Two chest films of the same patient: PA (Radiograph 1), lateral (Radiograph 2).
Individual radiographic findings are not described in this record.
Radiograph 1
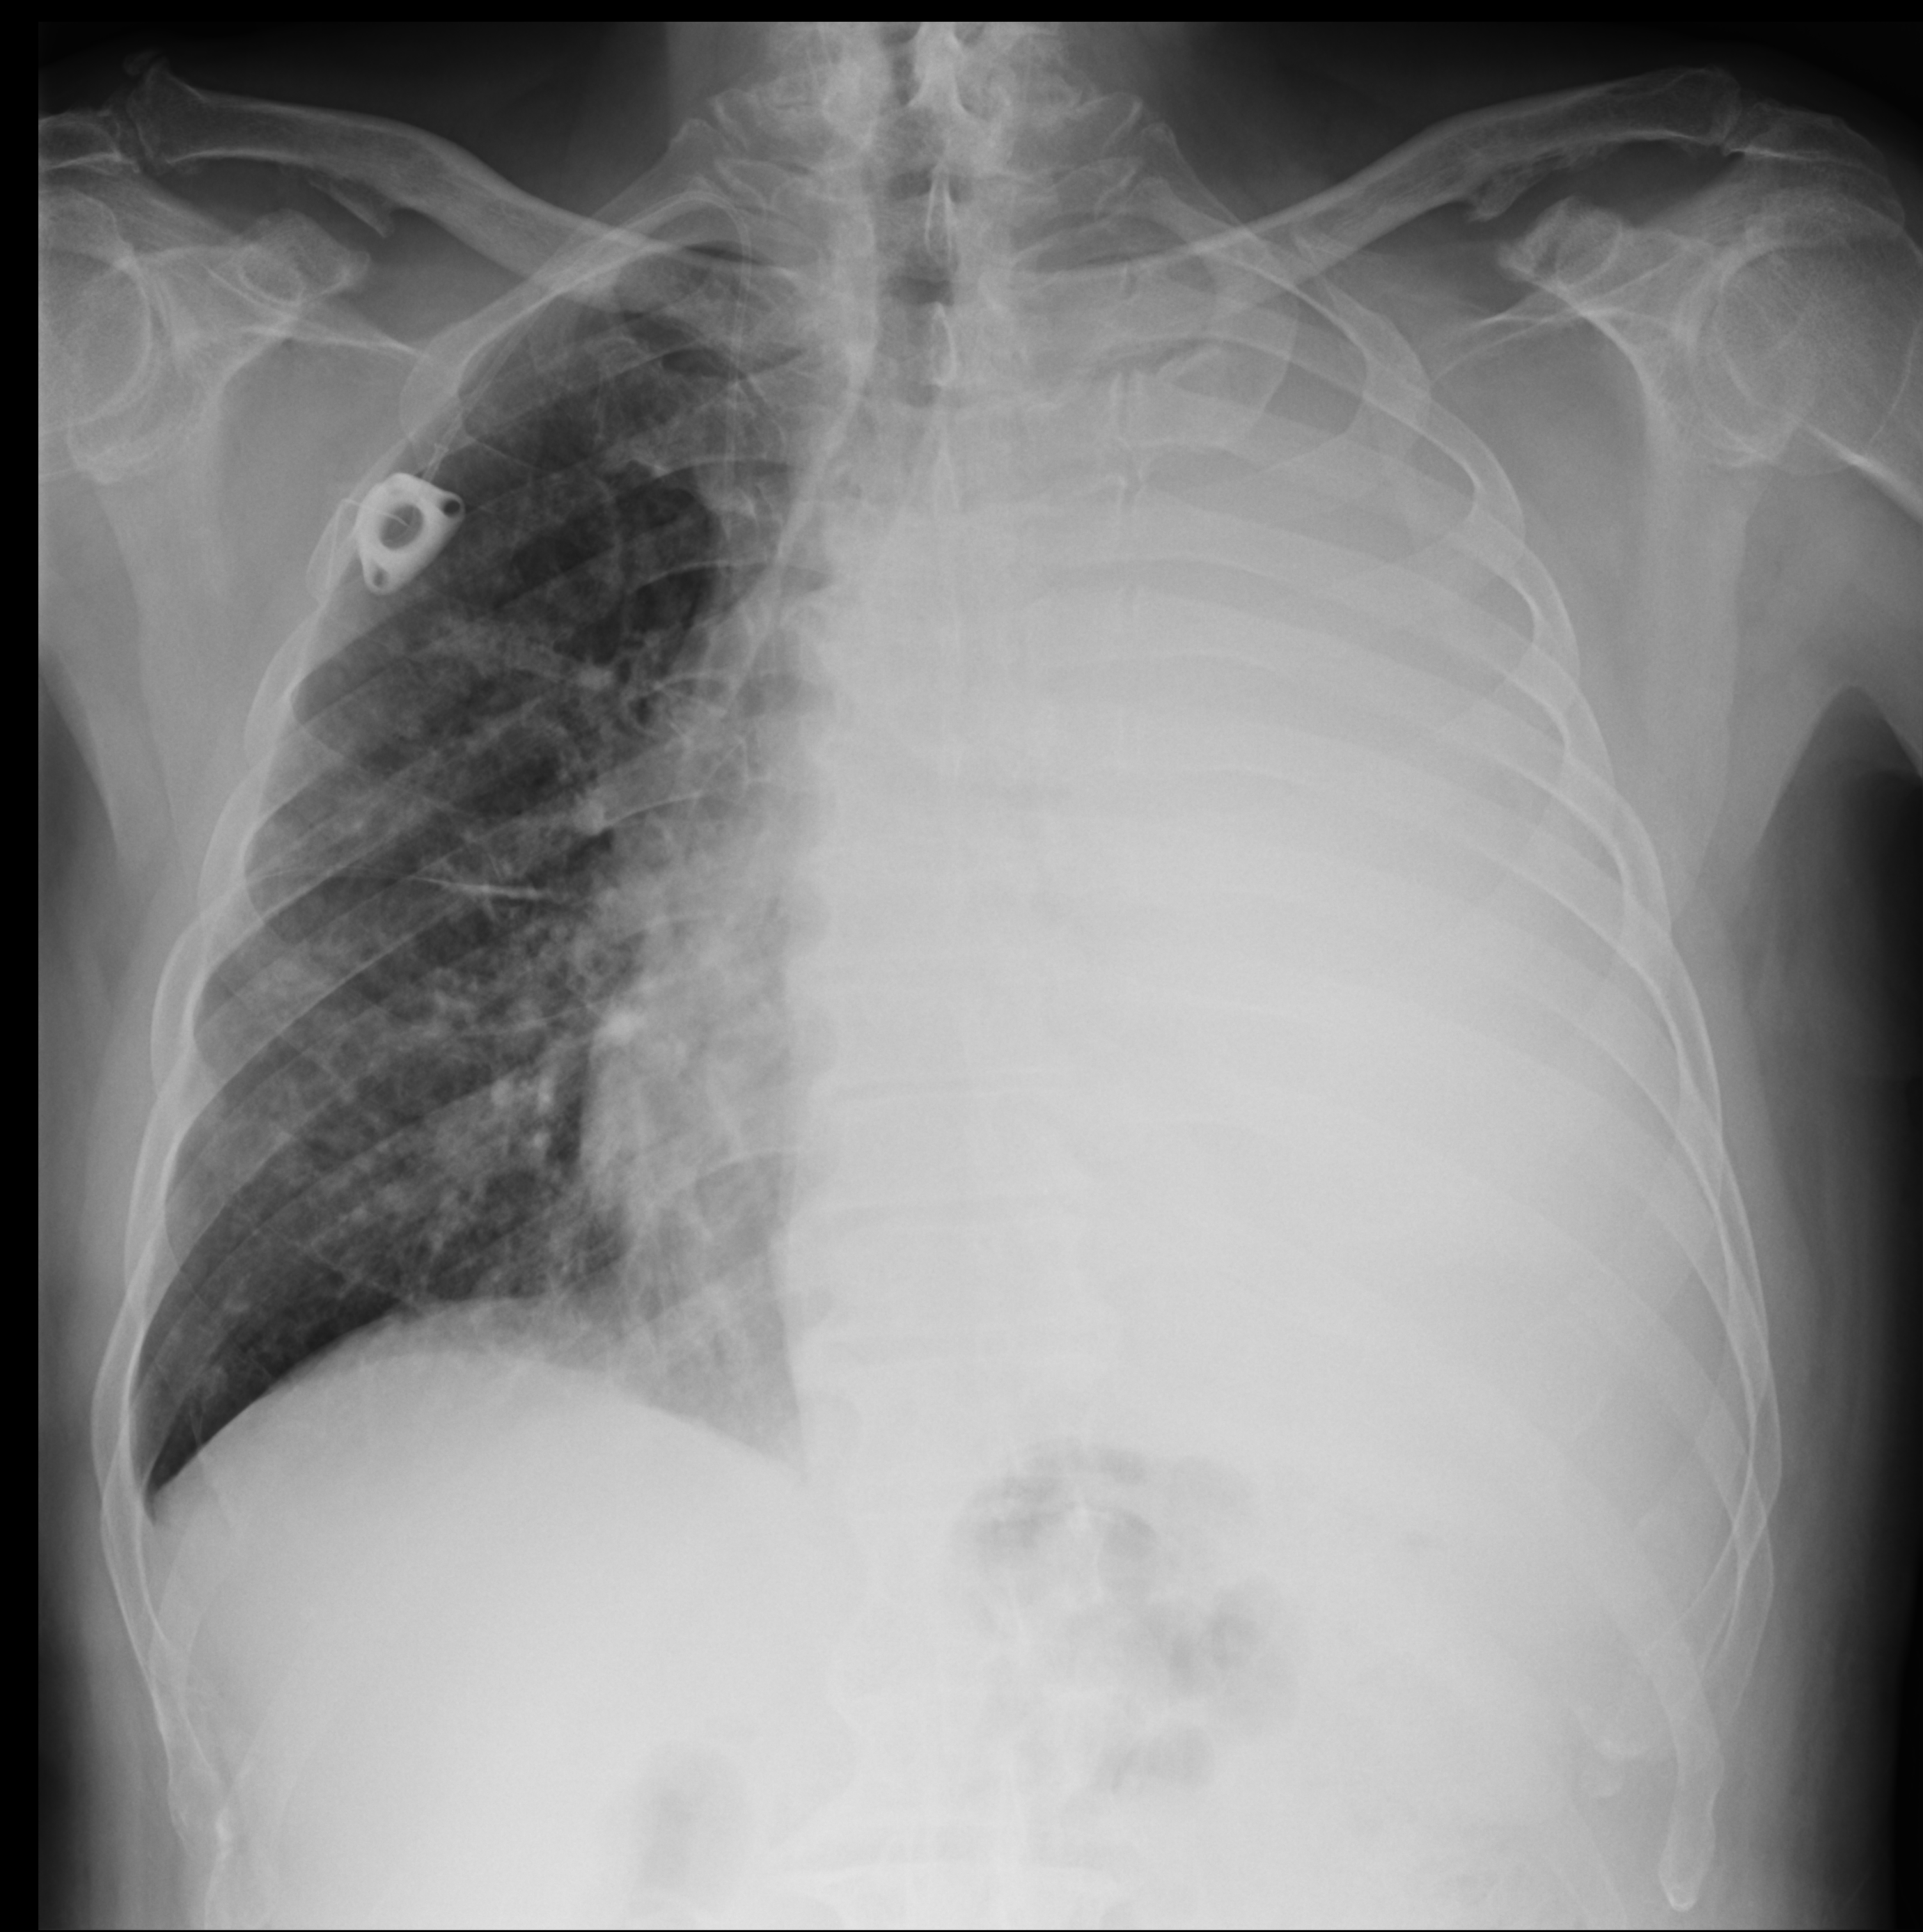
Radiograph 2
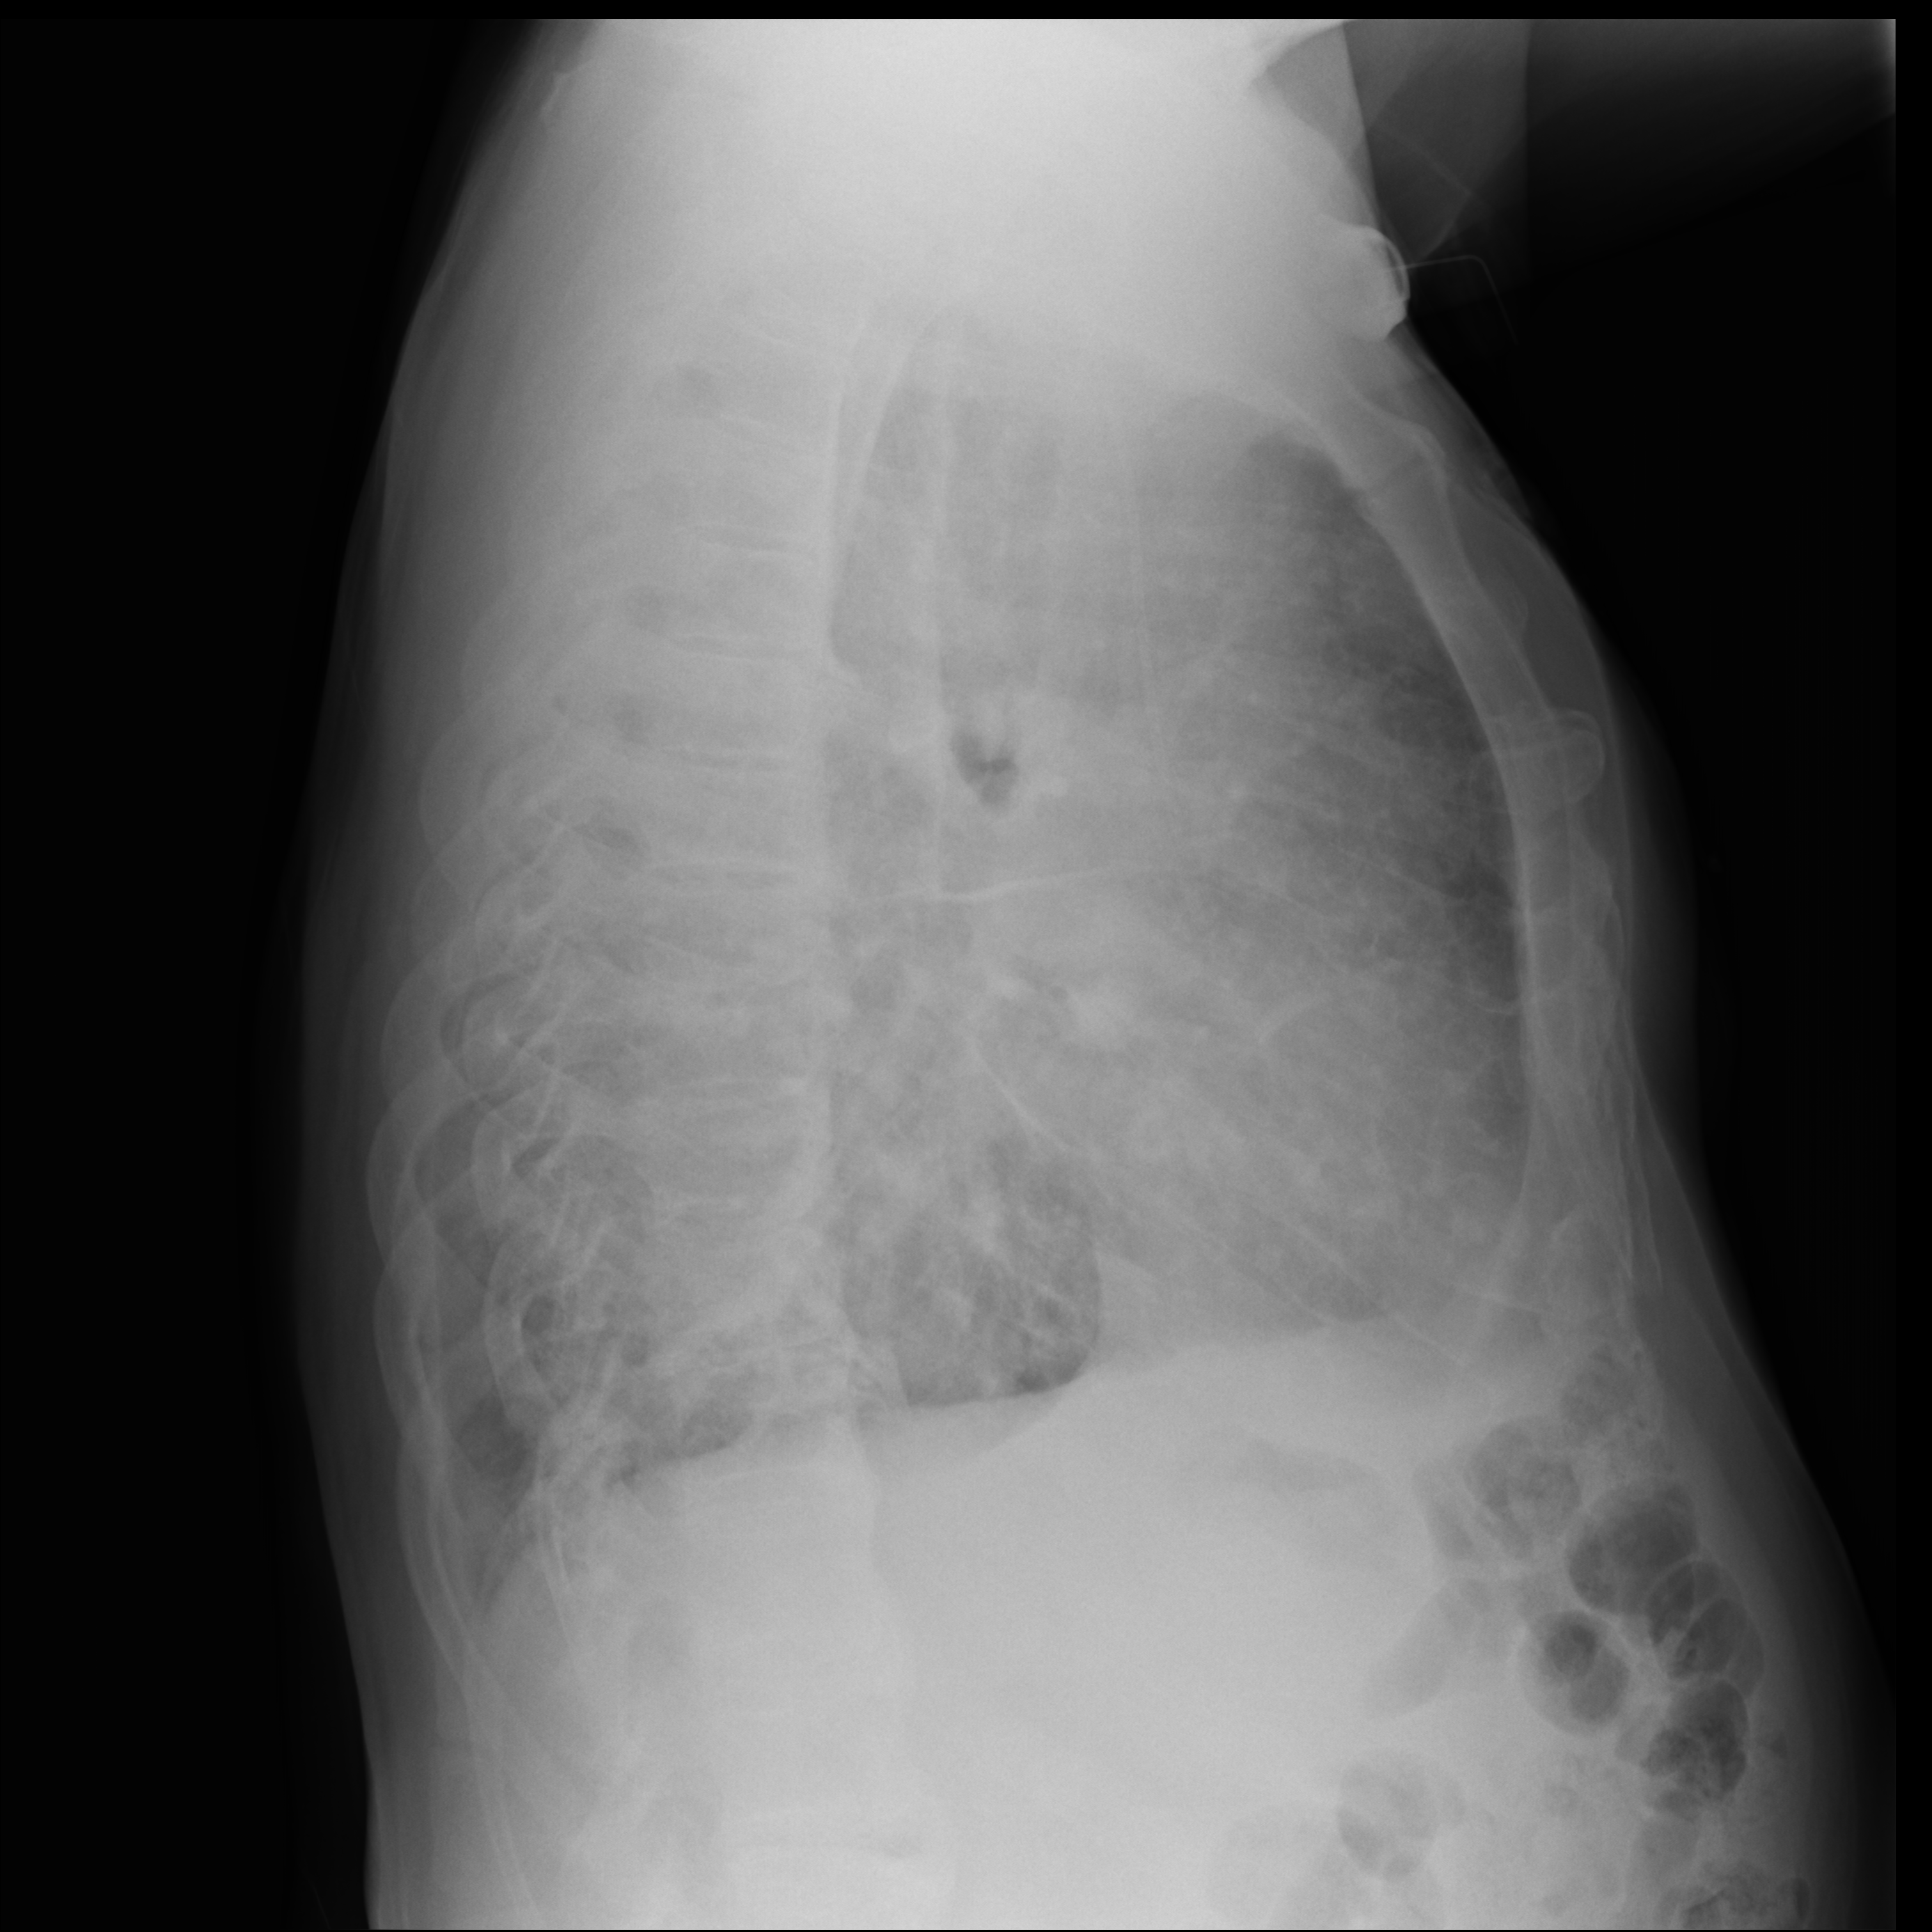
The patient's COVID-19 swab test came back negative.
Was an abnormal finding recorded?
Yes. An abnormal finding was recorded.